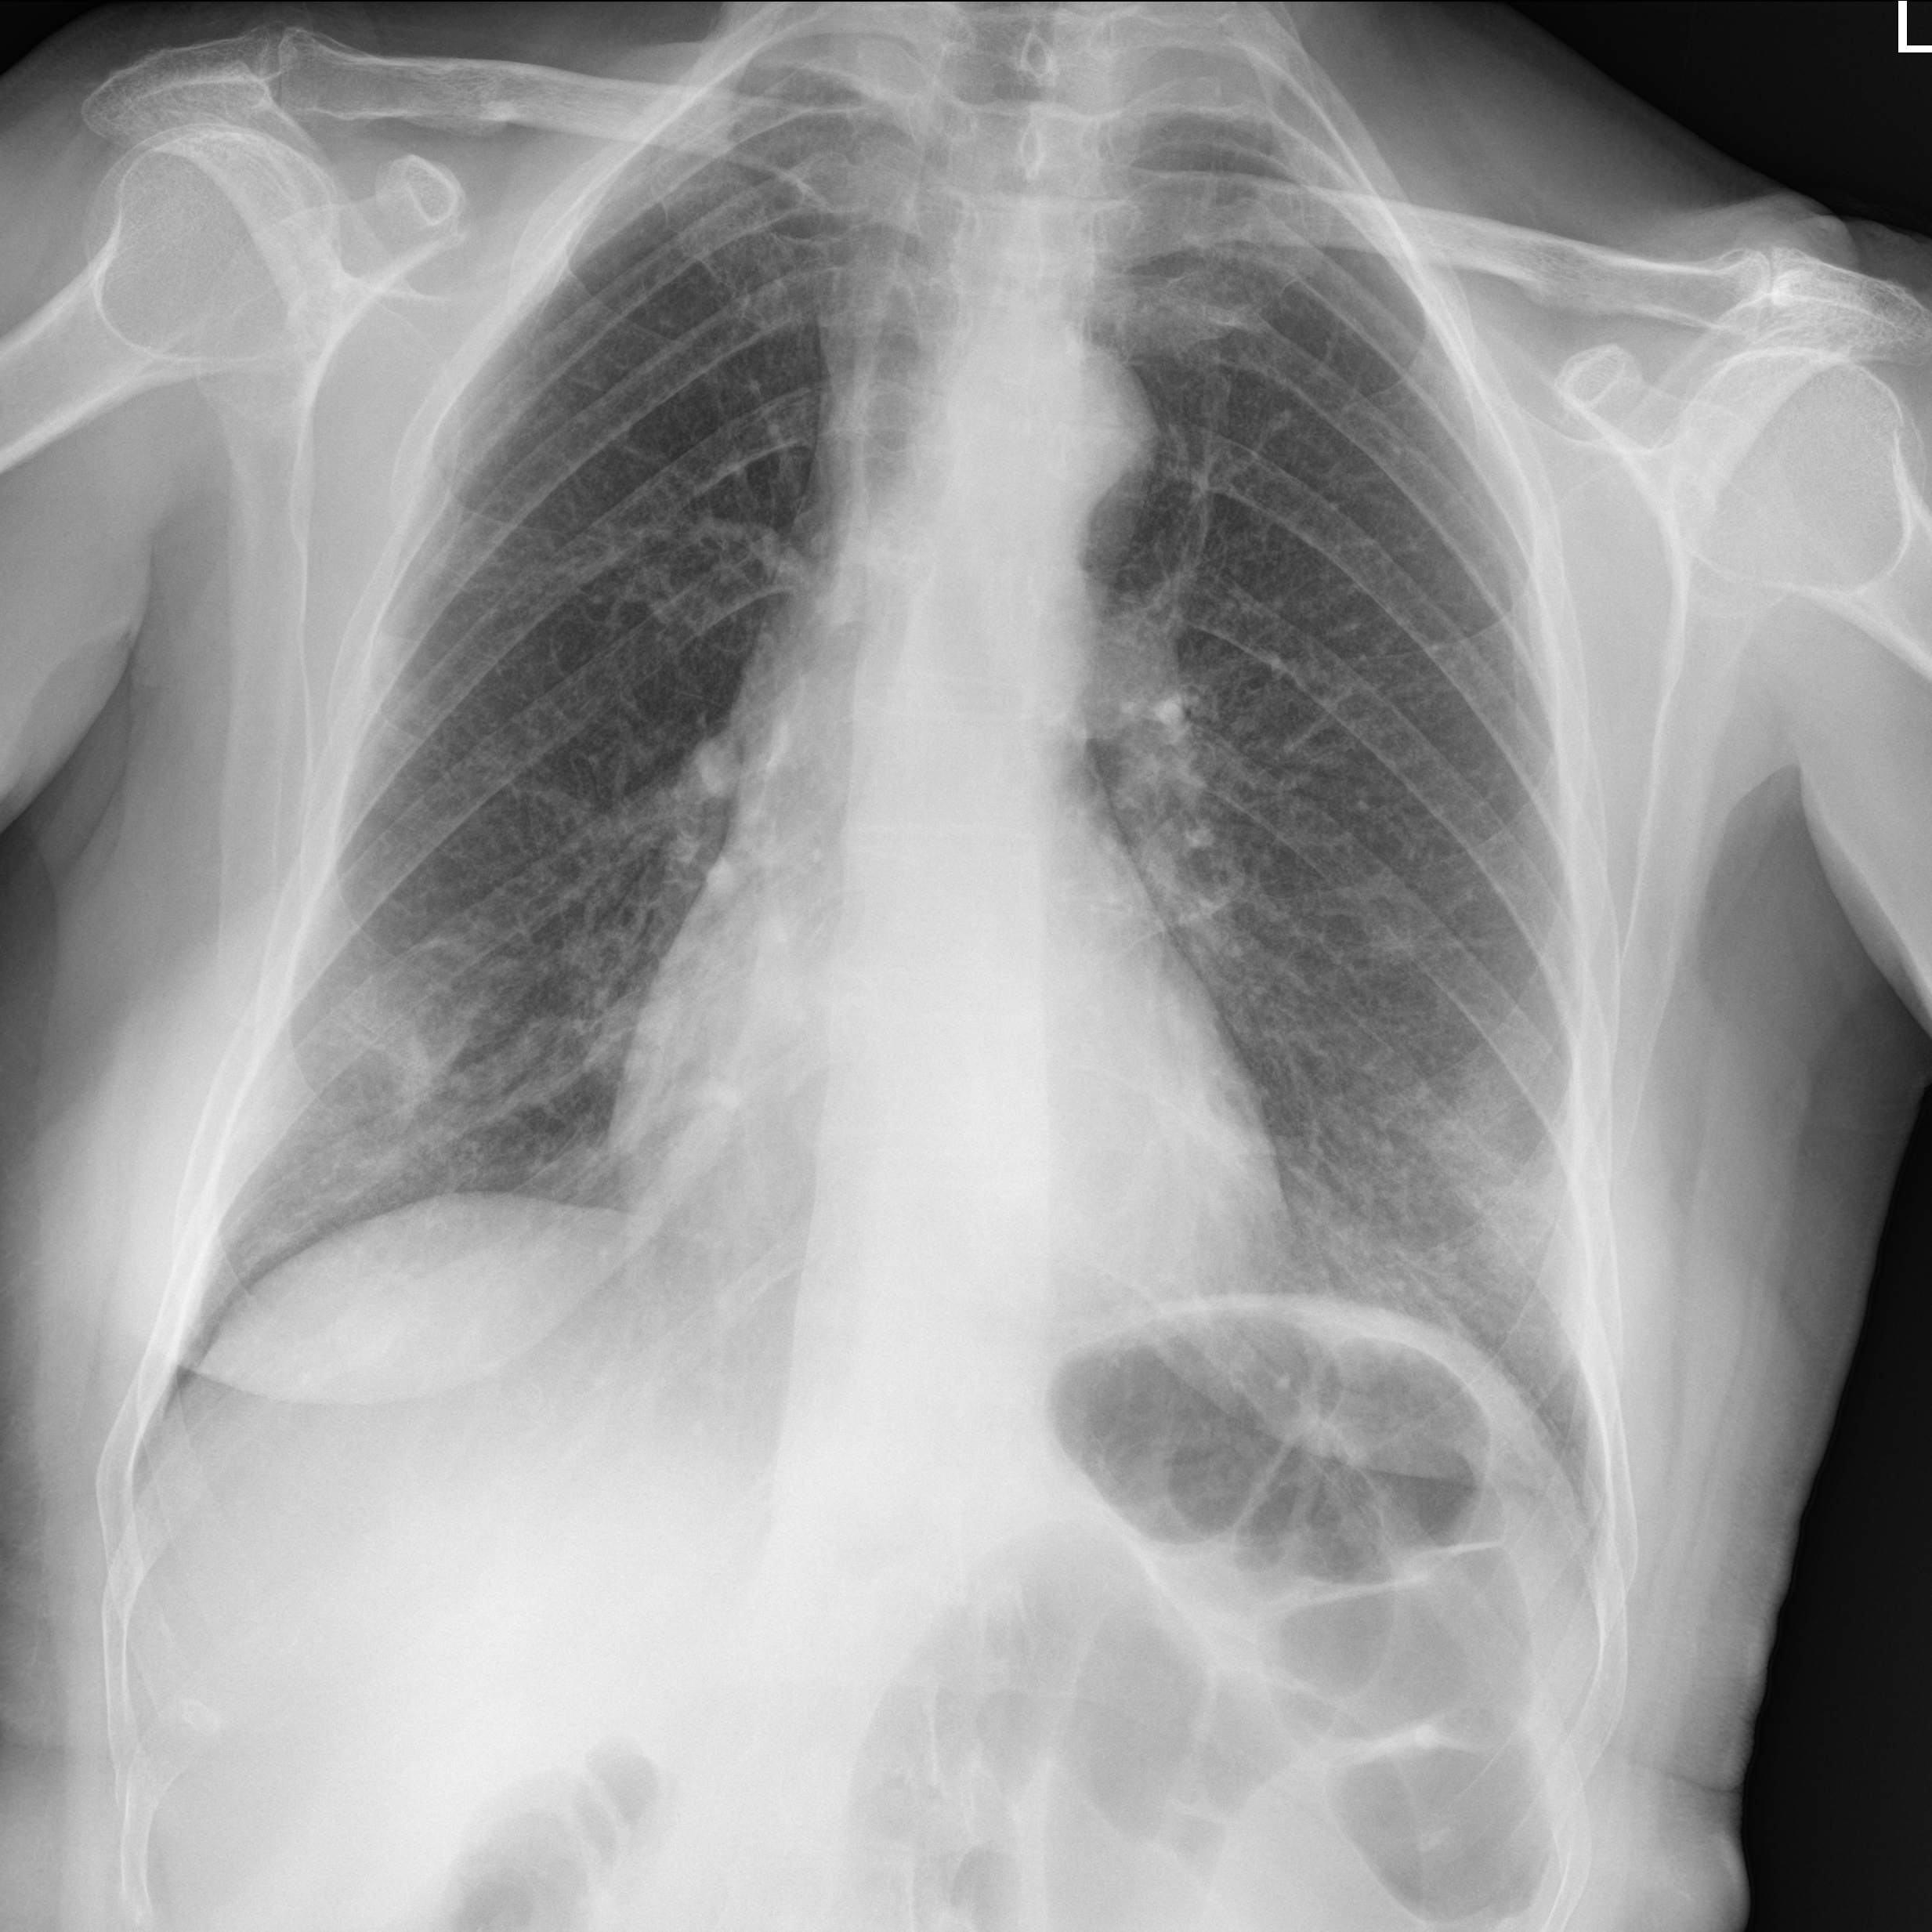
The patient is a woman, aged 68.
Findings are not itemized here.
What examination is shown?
This is a chest radiograph in the posteroanterior (PA) projection.
The patient tested positive for COVID-19 on a nasopharyngeal swab.